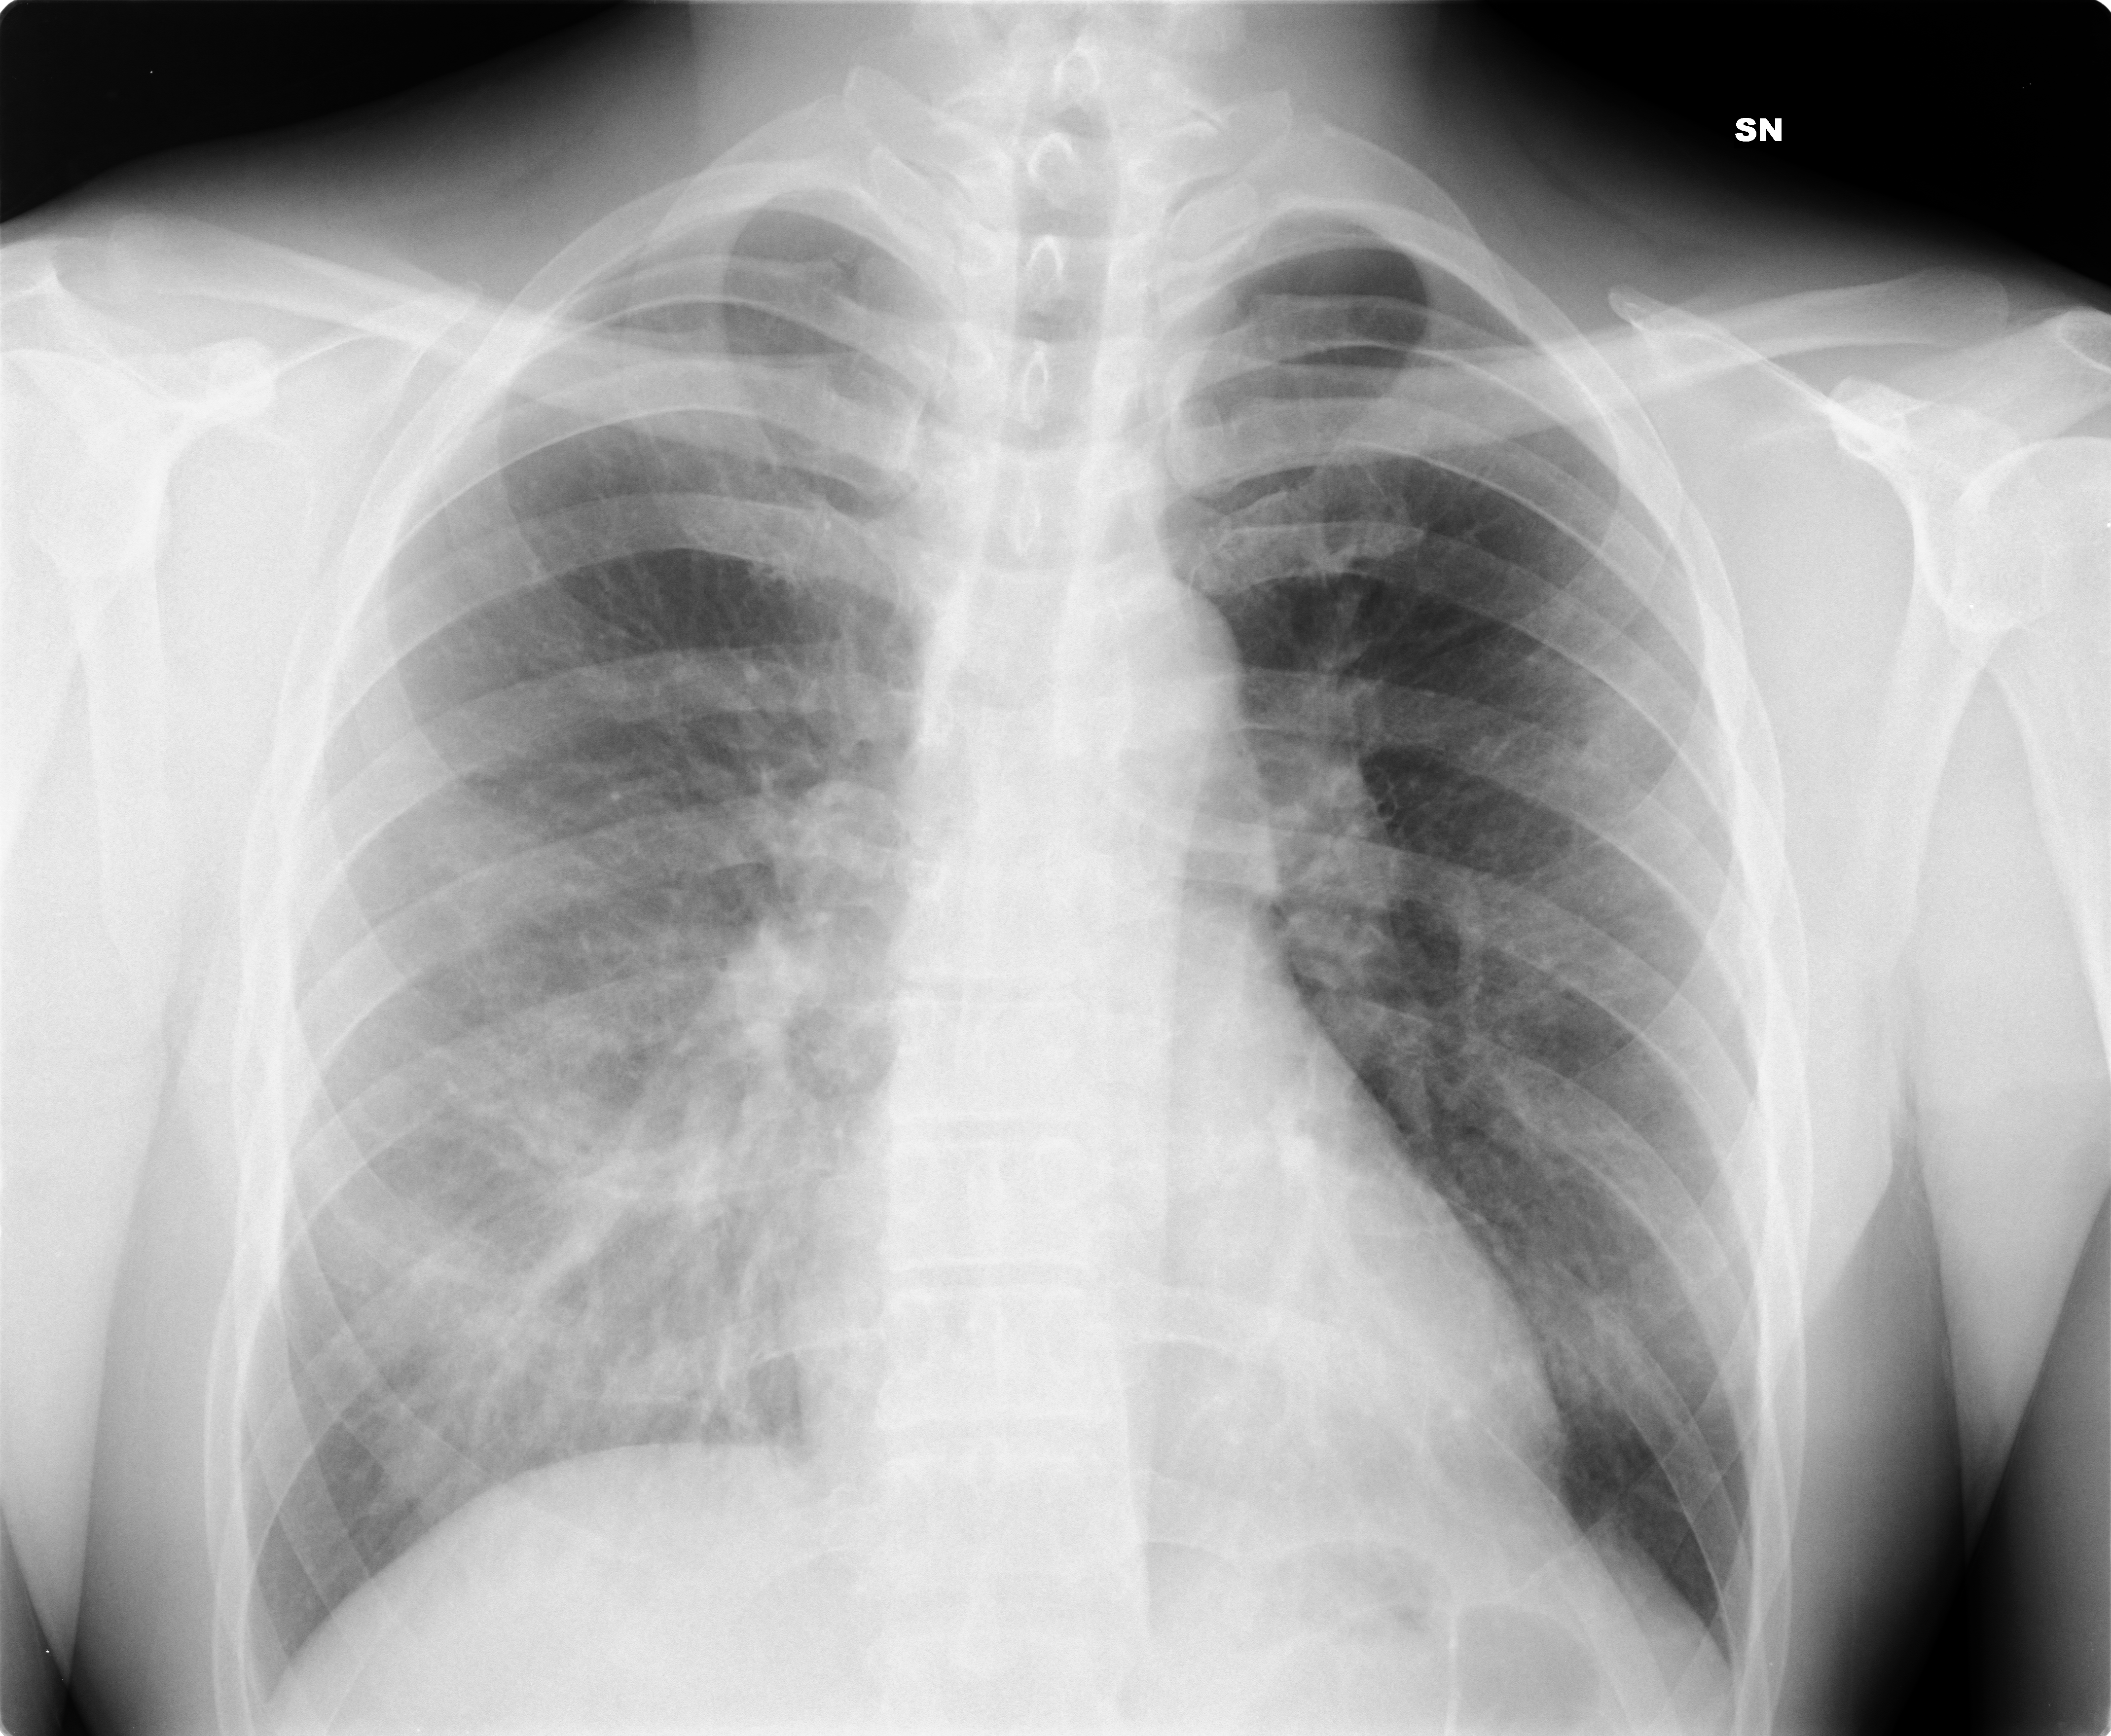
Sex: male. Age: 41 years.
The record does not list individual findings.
Chest X-ray.
LABORATORY (SARS-CoV-2, nasopharyngeal swab):
Positive.
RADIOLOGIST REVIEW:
Radiological finding recorded.